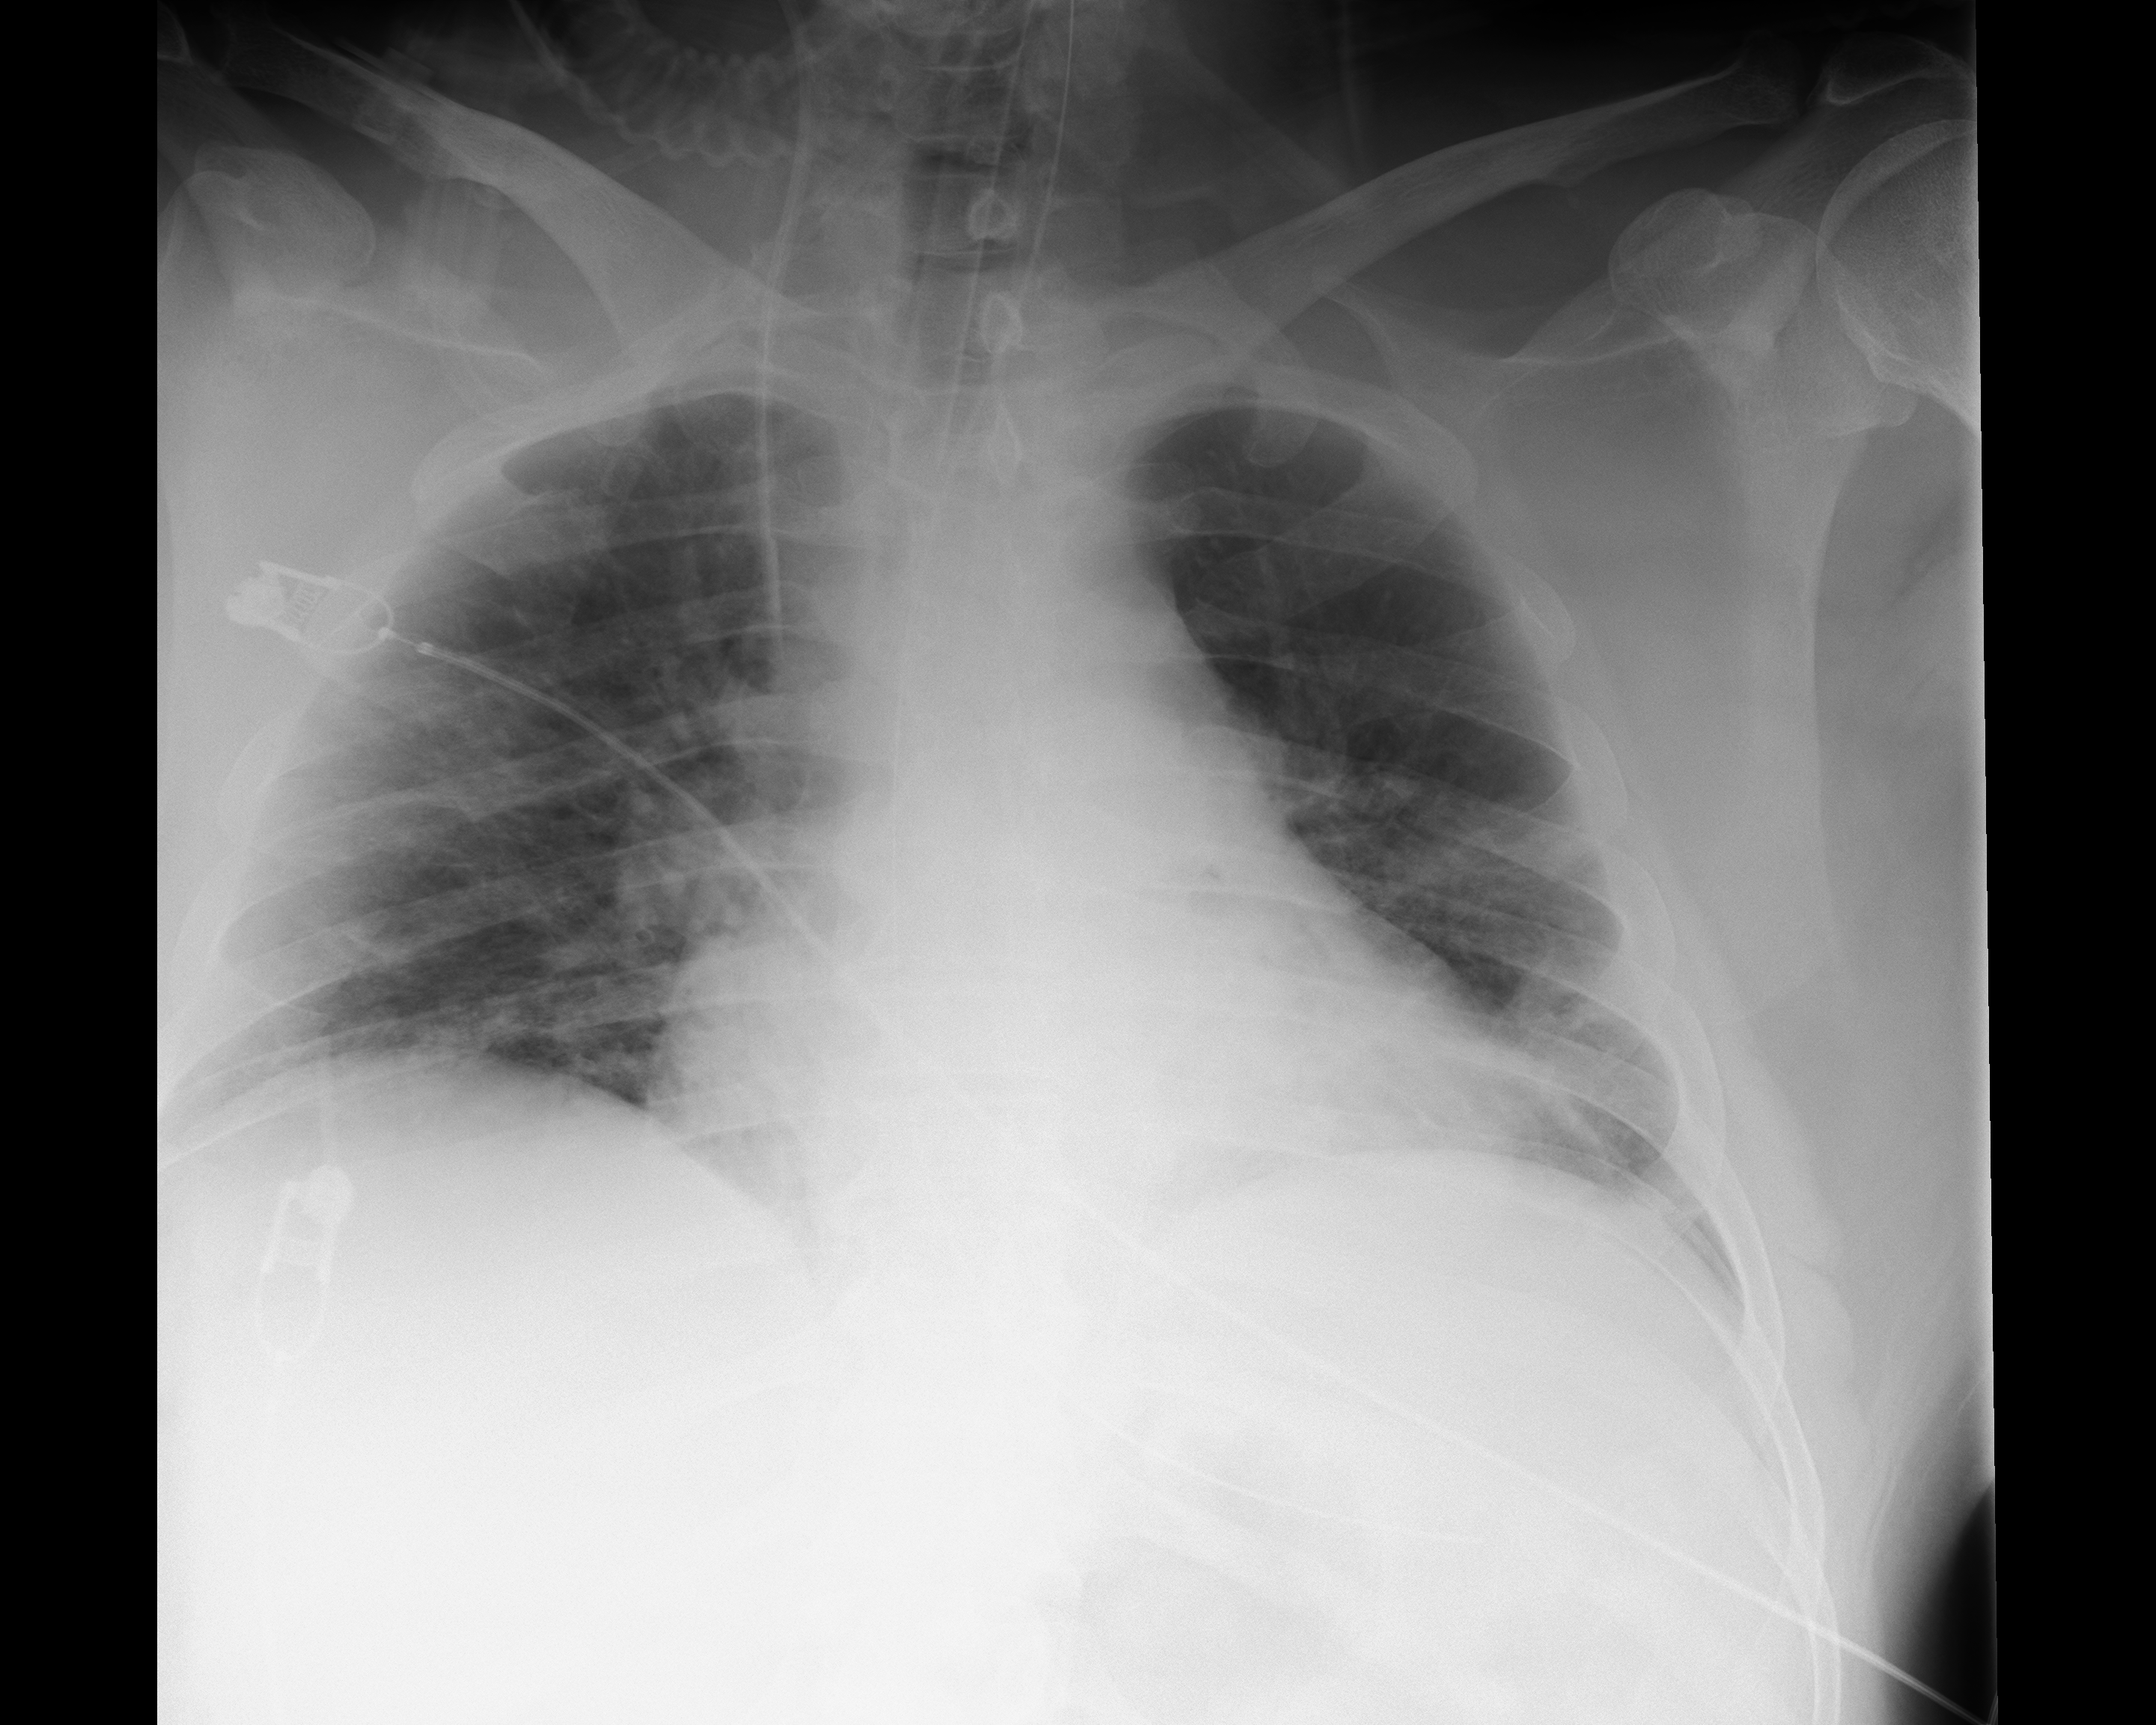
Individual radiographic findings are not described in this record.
{
  "exam": "chest radiograph",
  "covid19_swab": "positive (virus detected)"
}